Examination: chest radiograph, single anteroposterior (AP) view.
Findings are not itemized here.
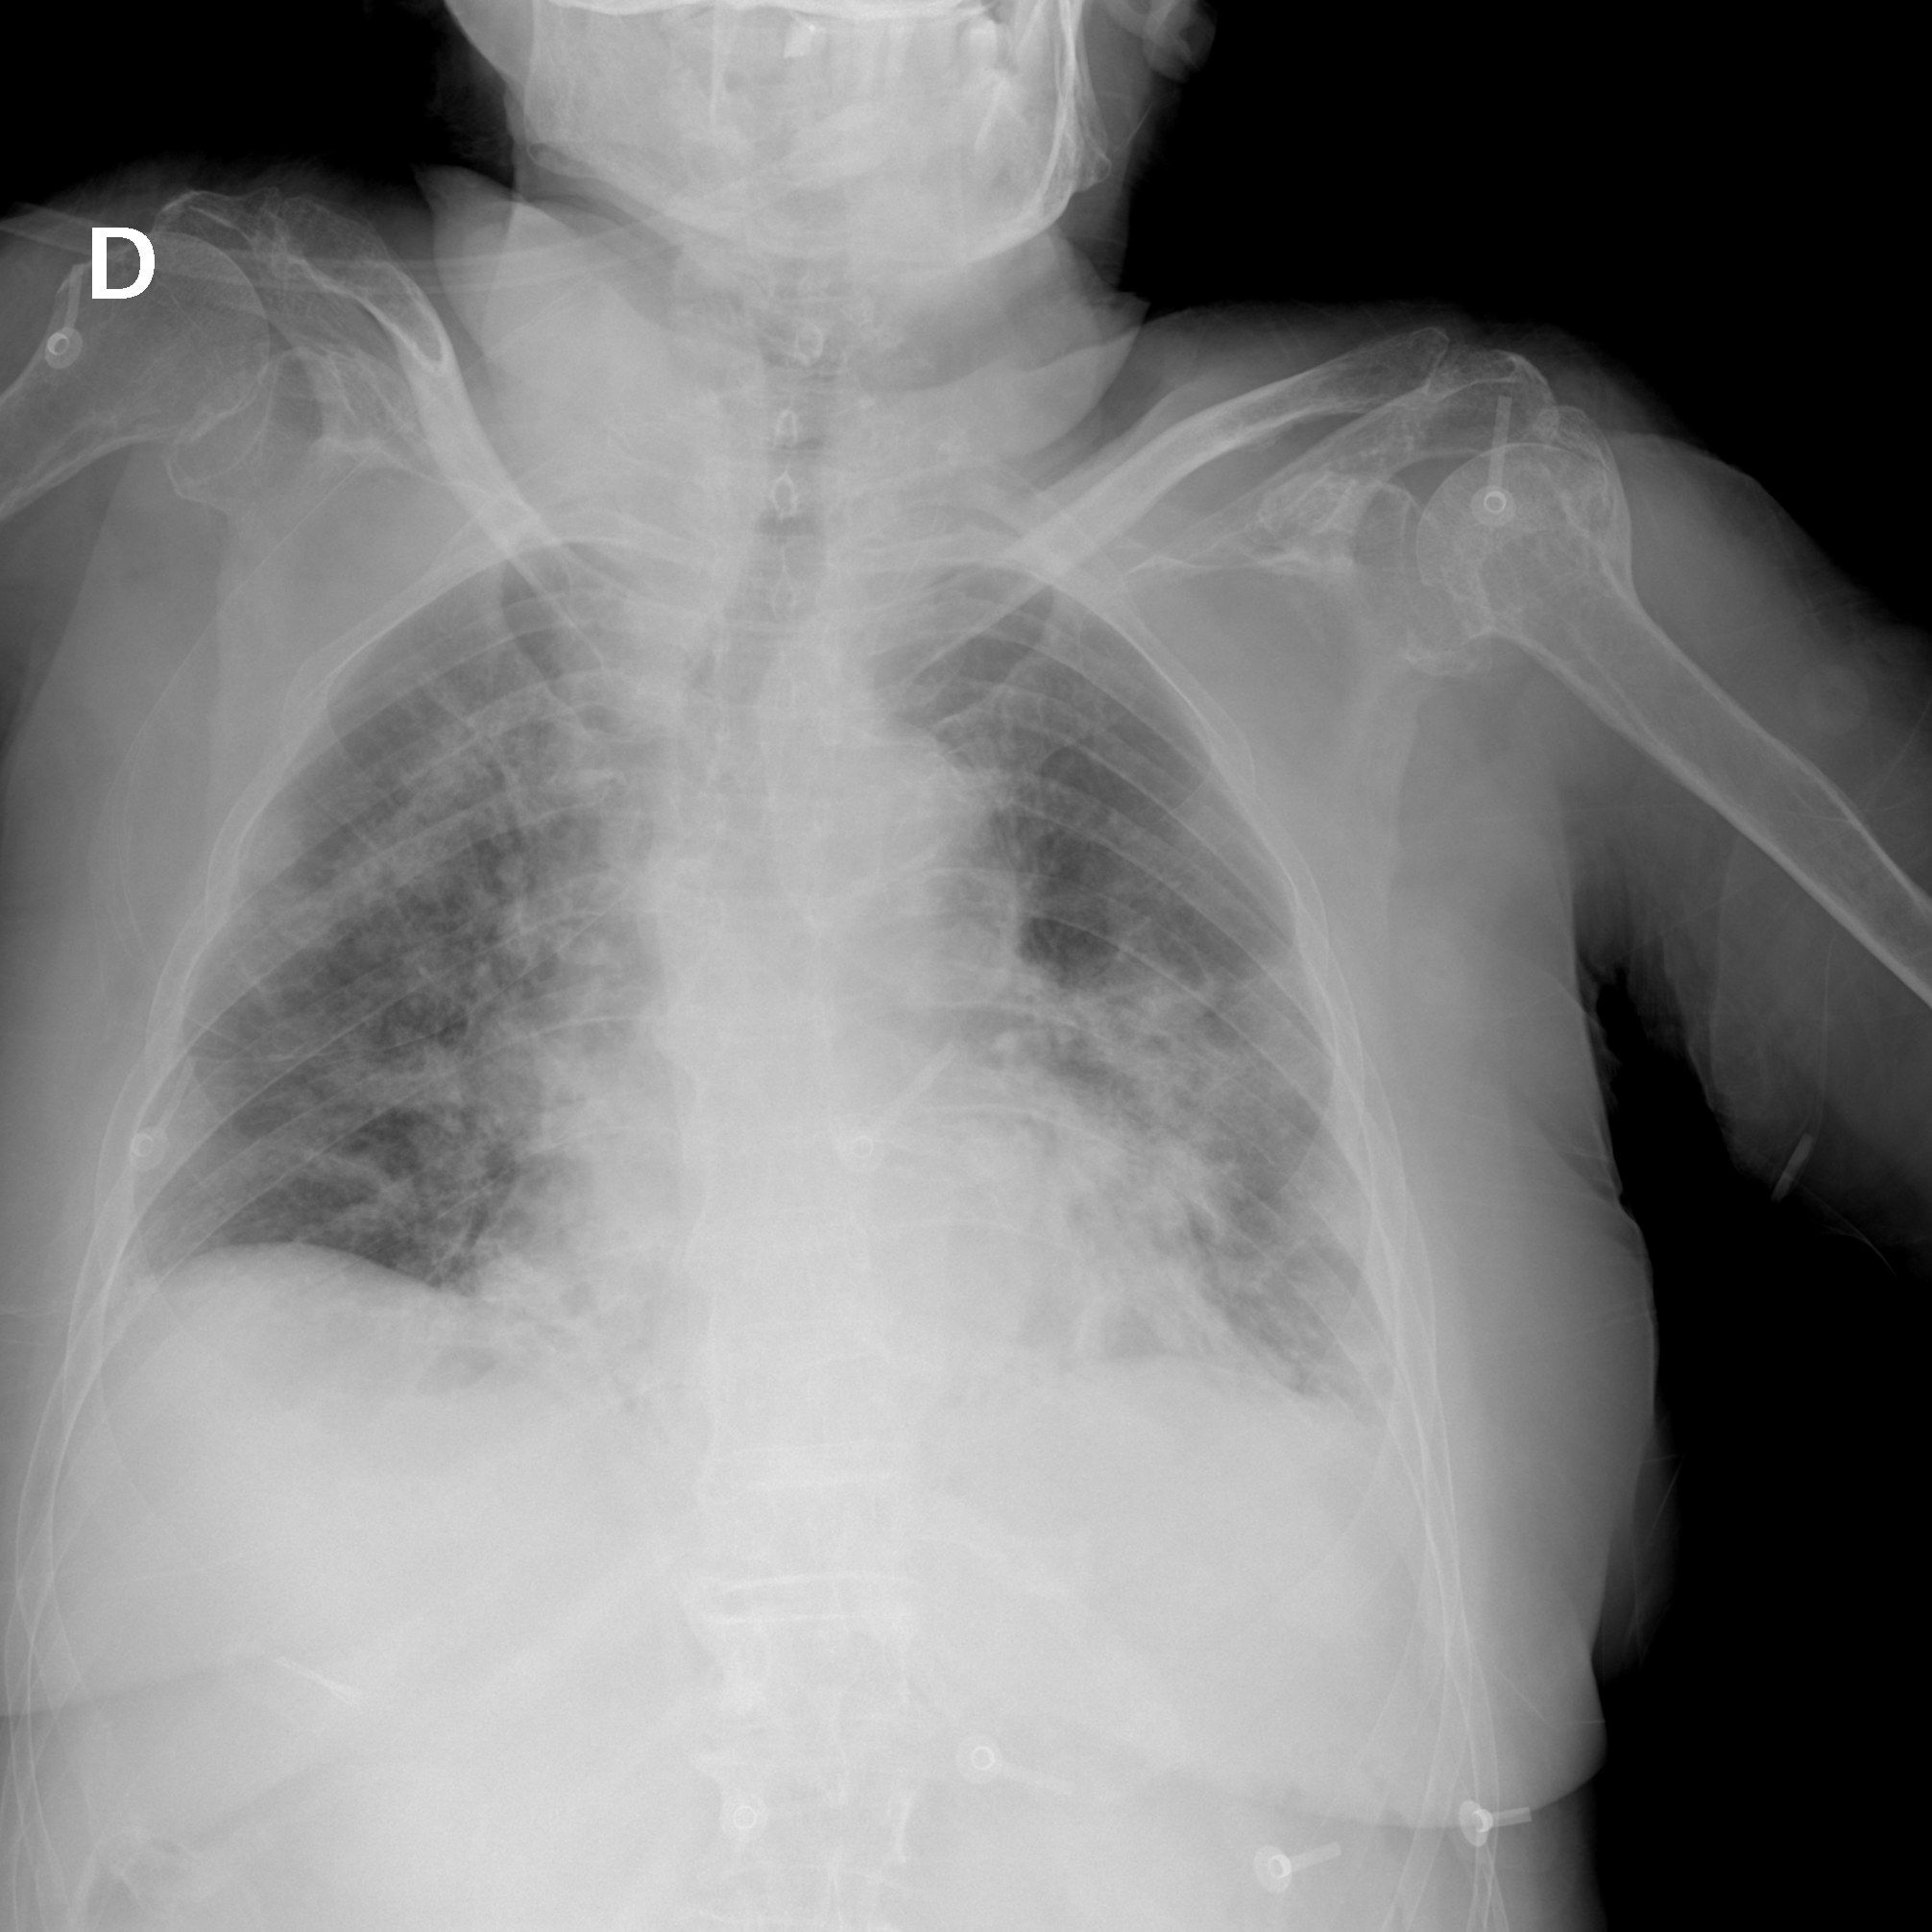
{"sars_cov_2_swab": "positive (virus detected)"}